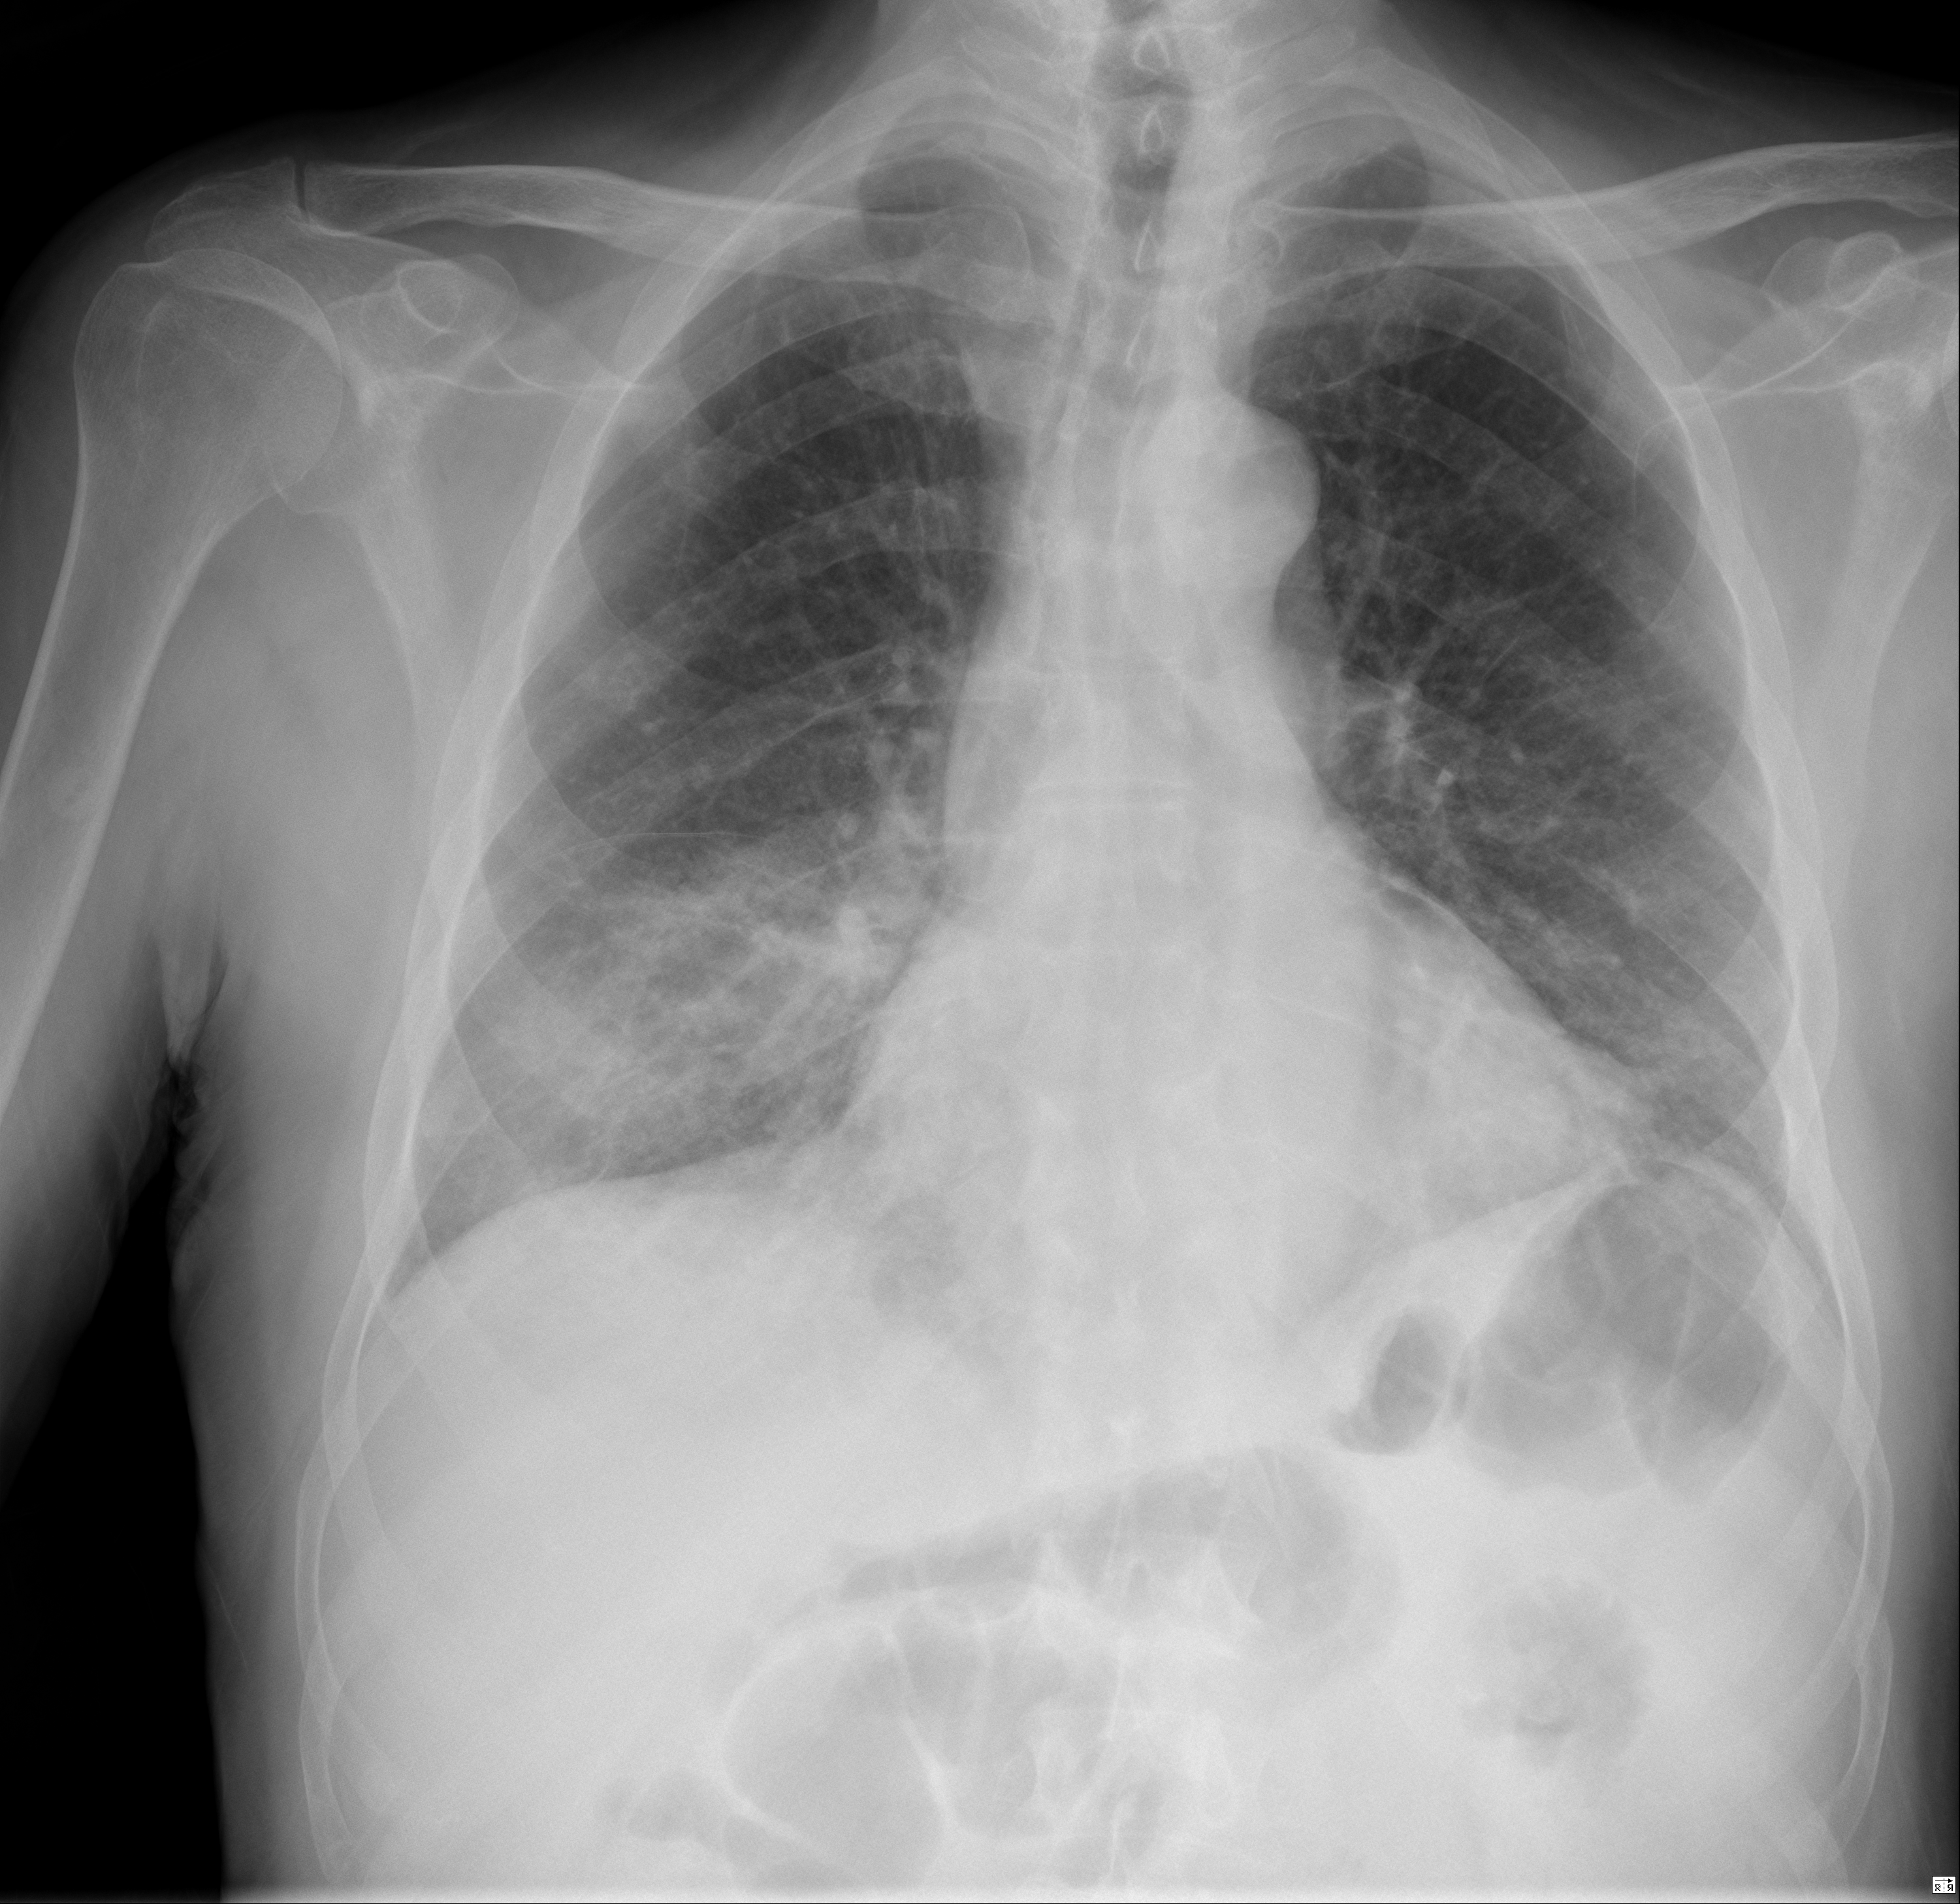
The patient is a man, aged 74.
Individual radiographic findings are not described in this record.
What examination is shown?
Examination: chest radiograph, single PA view.
The patient tested positive for COVID-19 on a nasopharyngeal swab.